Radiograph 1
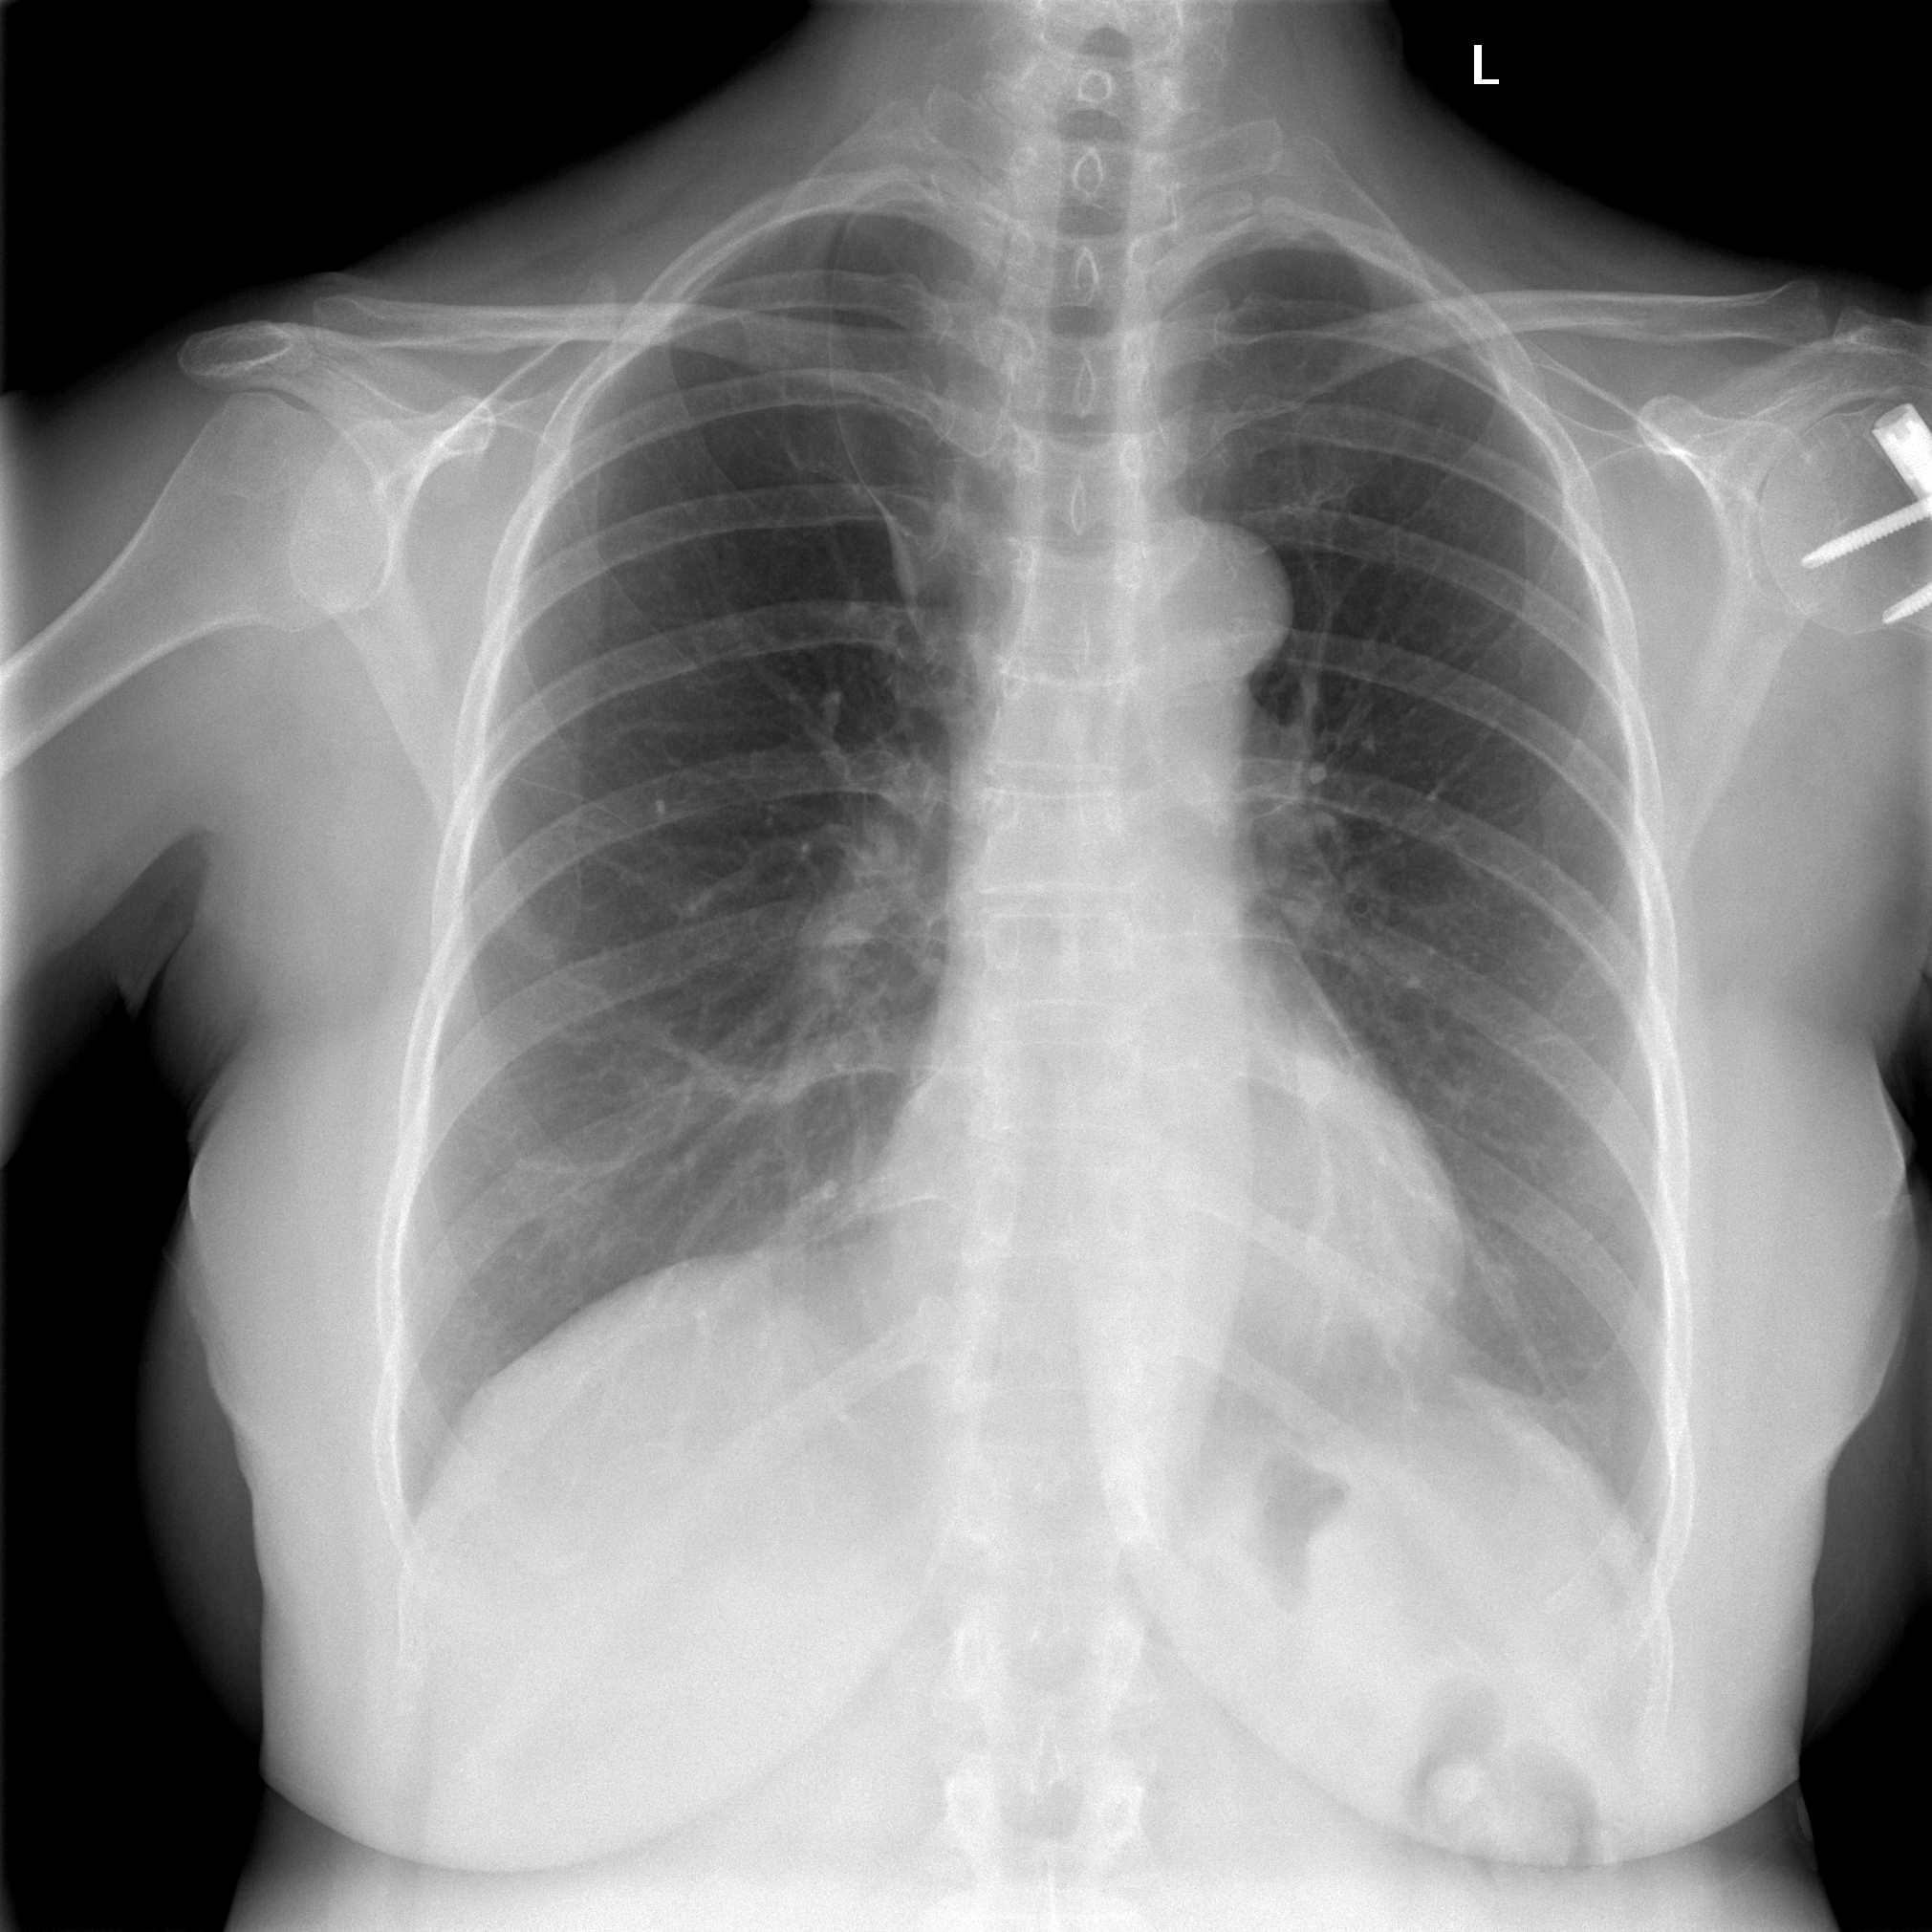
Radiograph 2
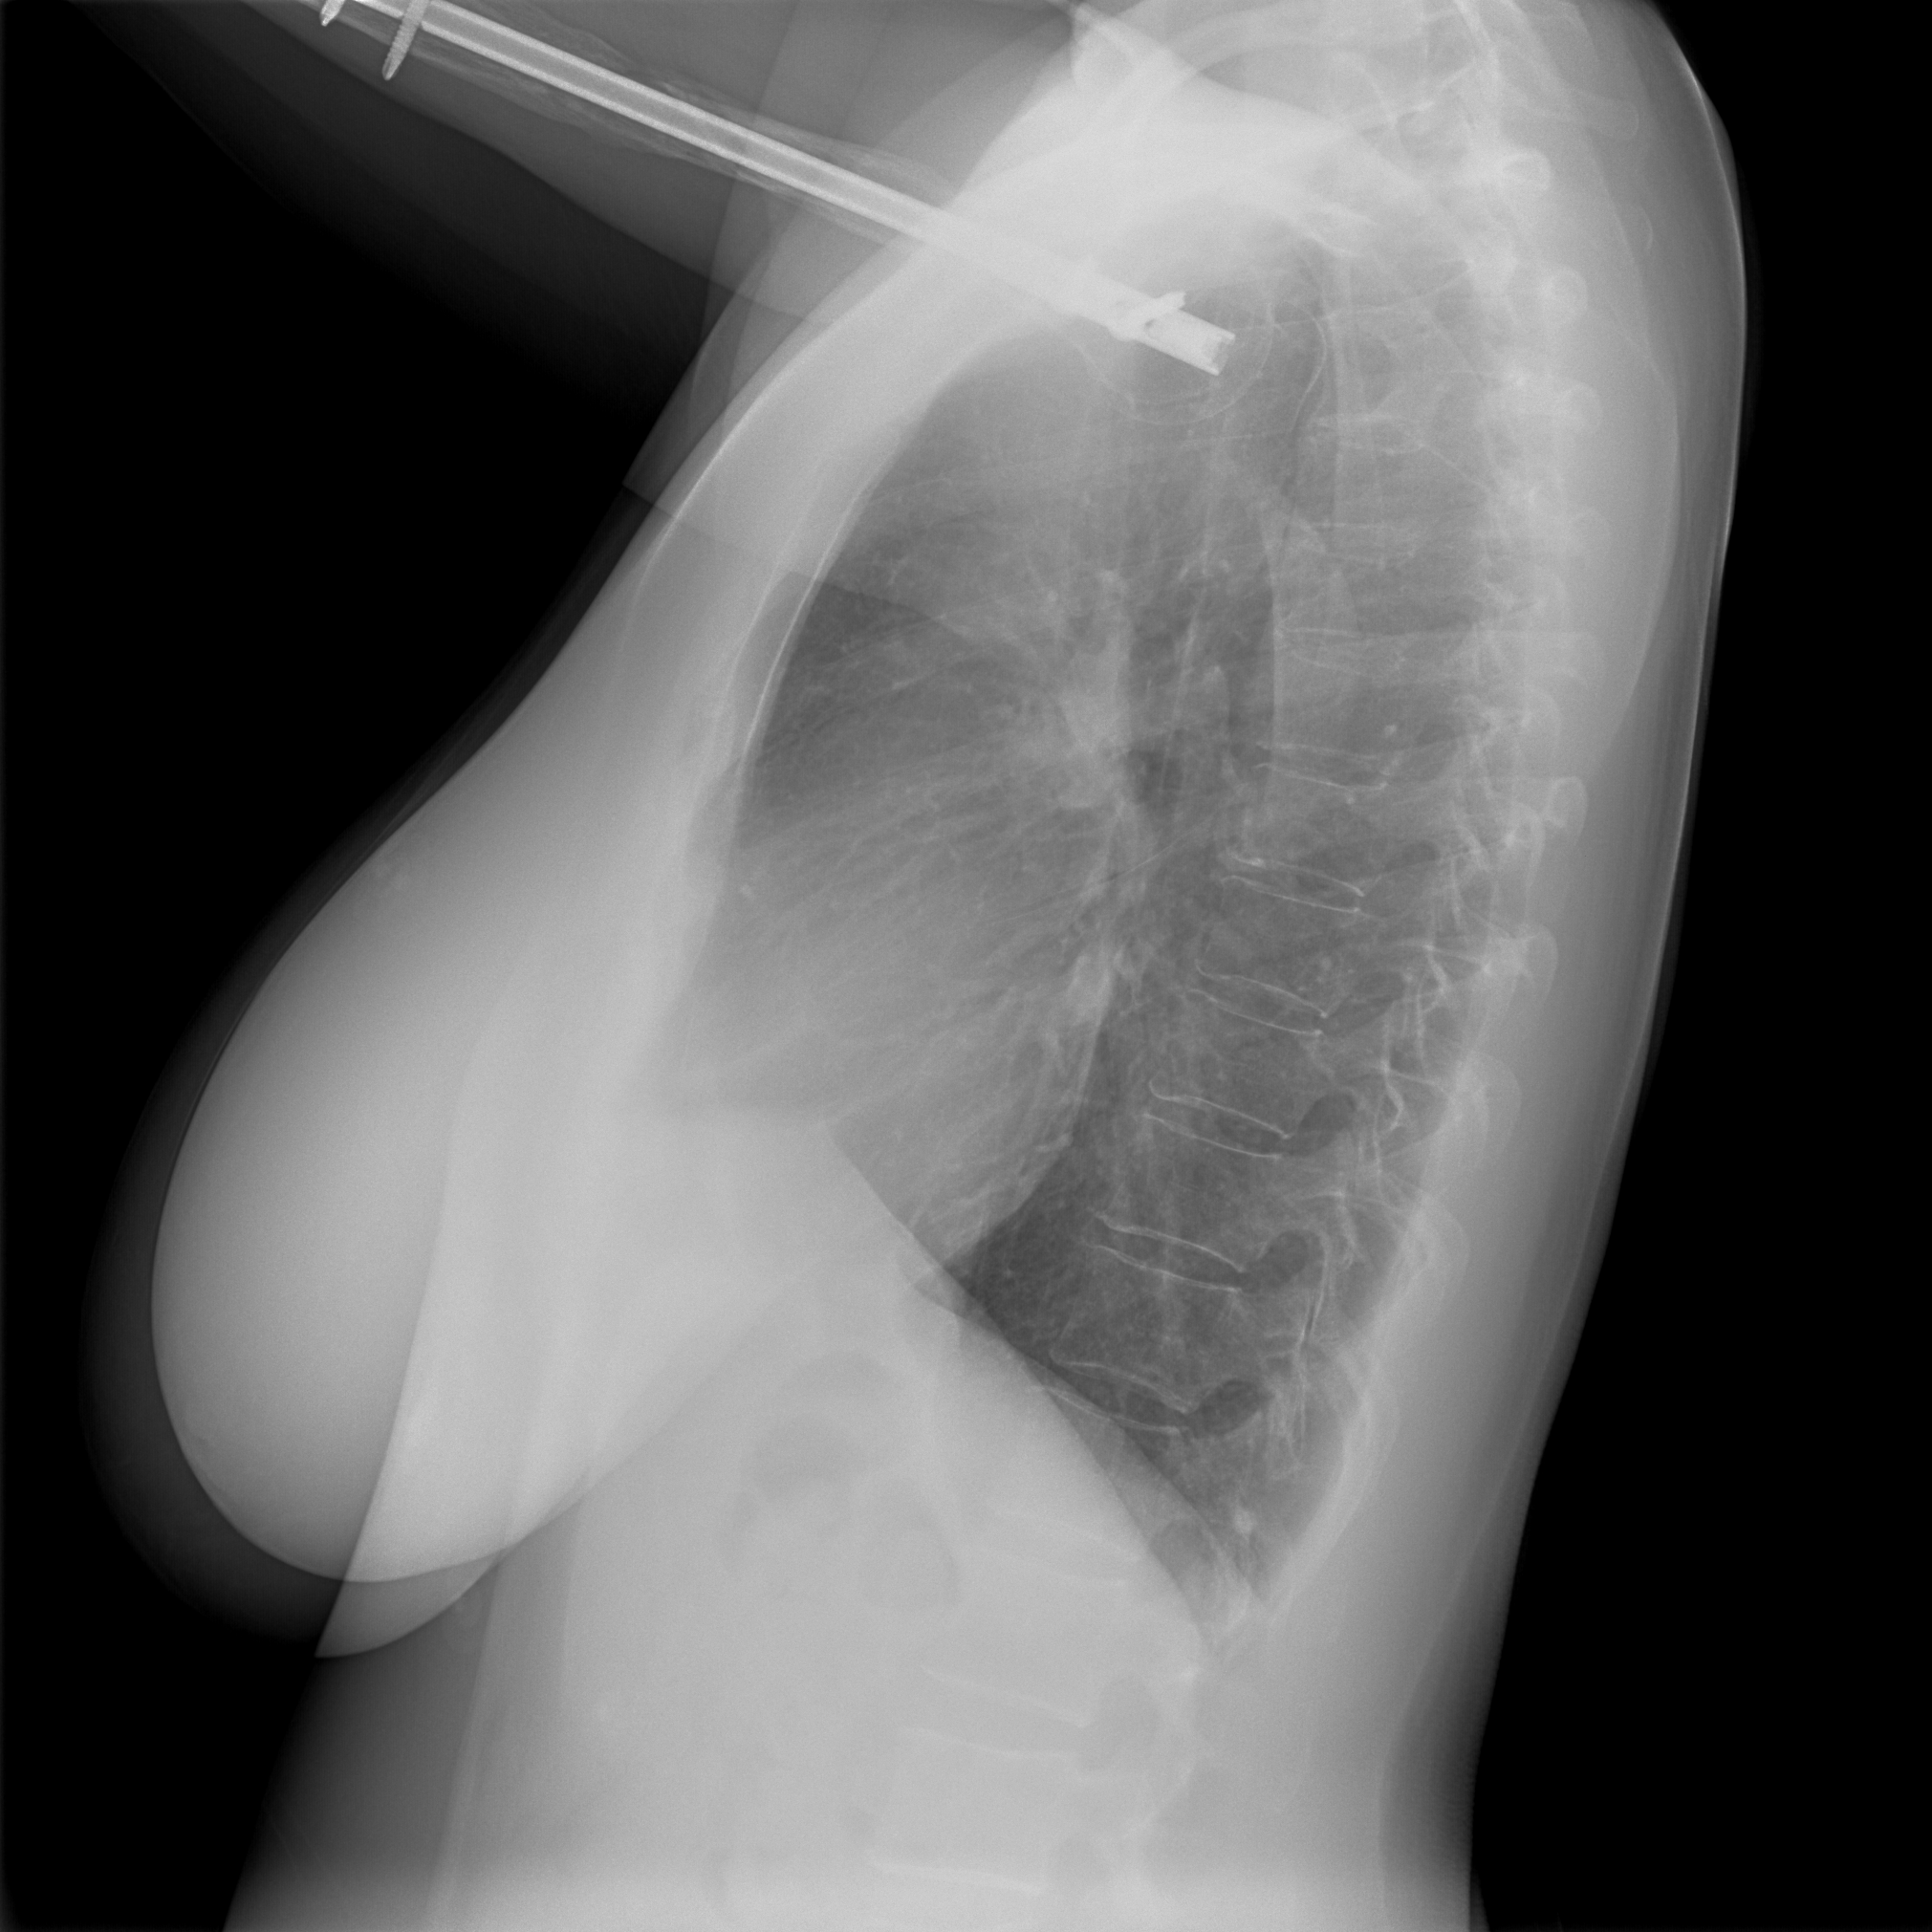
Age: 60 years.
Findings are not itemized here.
Examination: chest X-ray
Projection: PA (Radiograph 1), lateral (Radiograph 2)
Sex: female
COVID-19 swab: positive (virus detected)
Recorded assessment: no apparent lung pathology